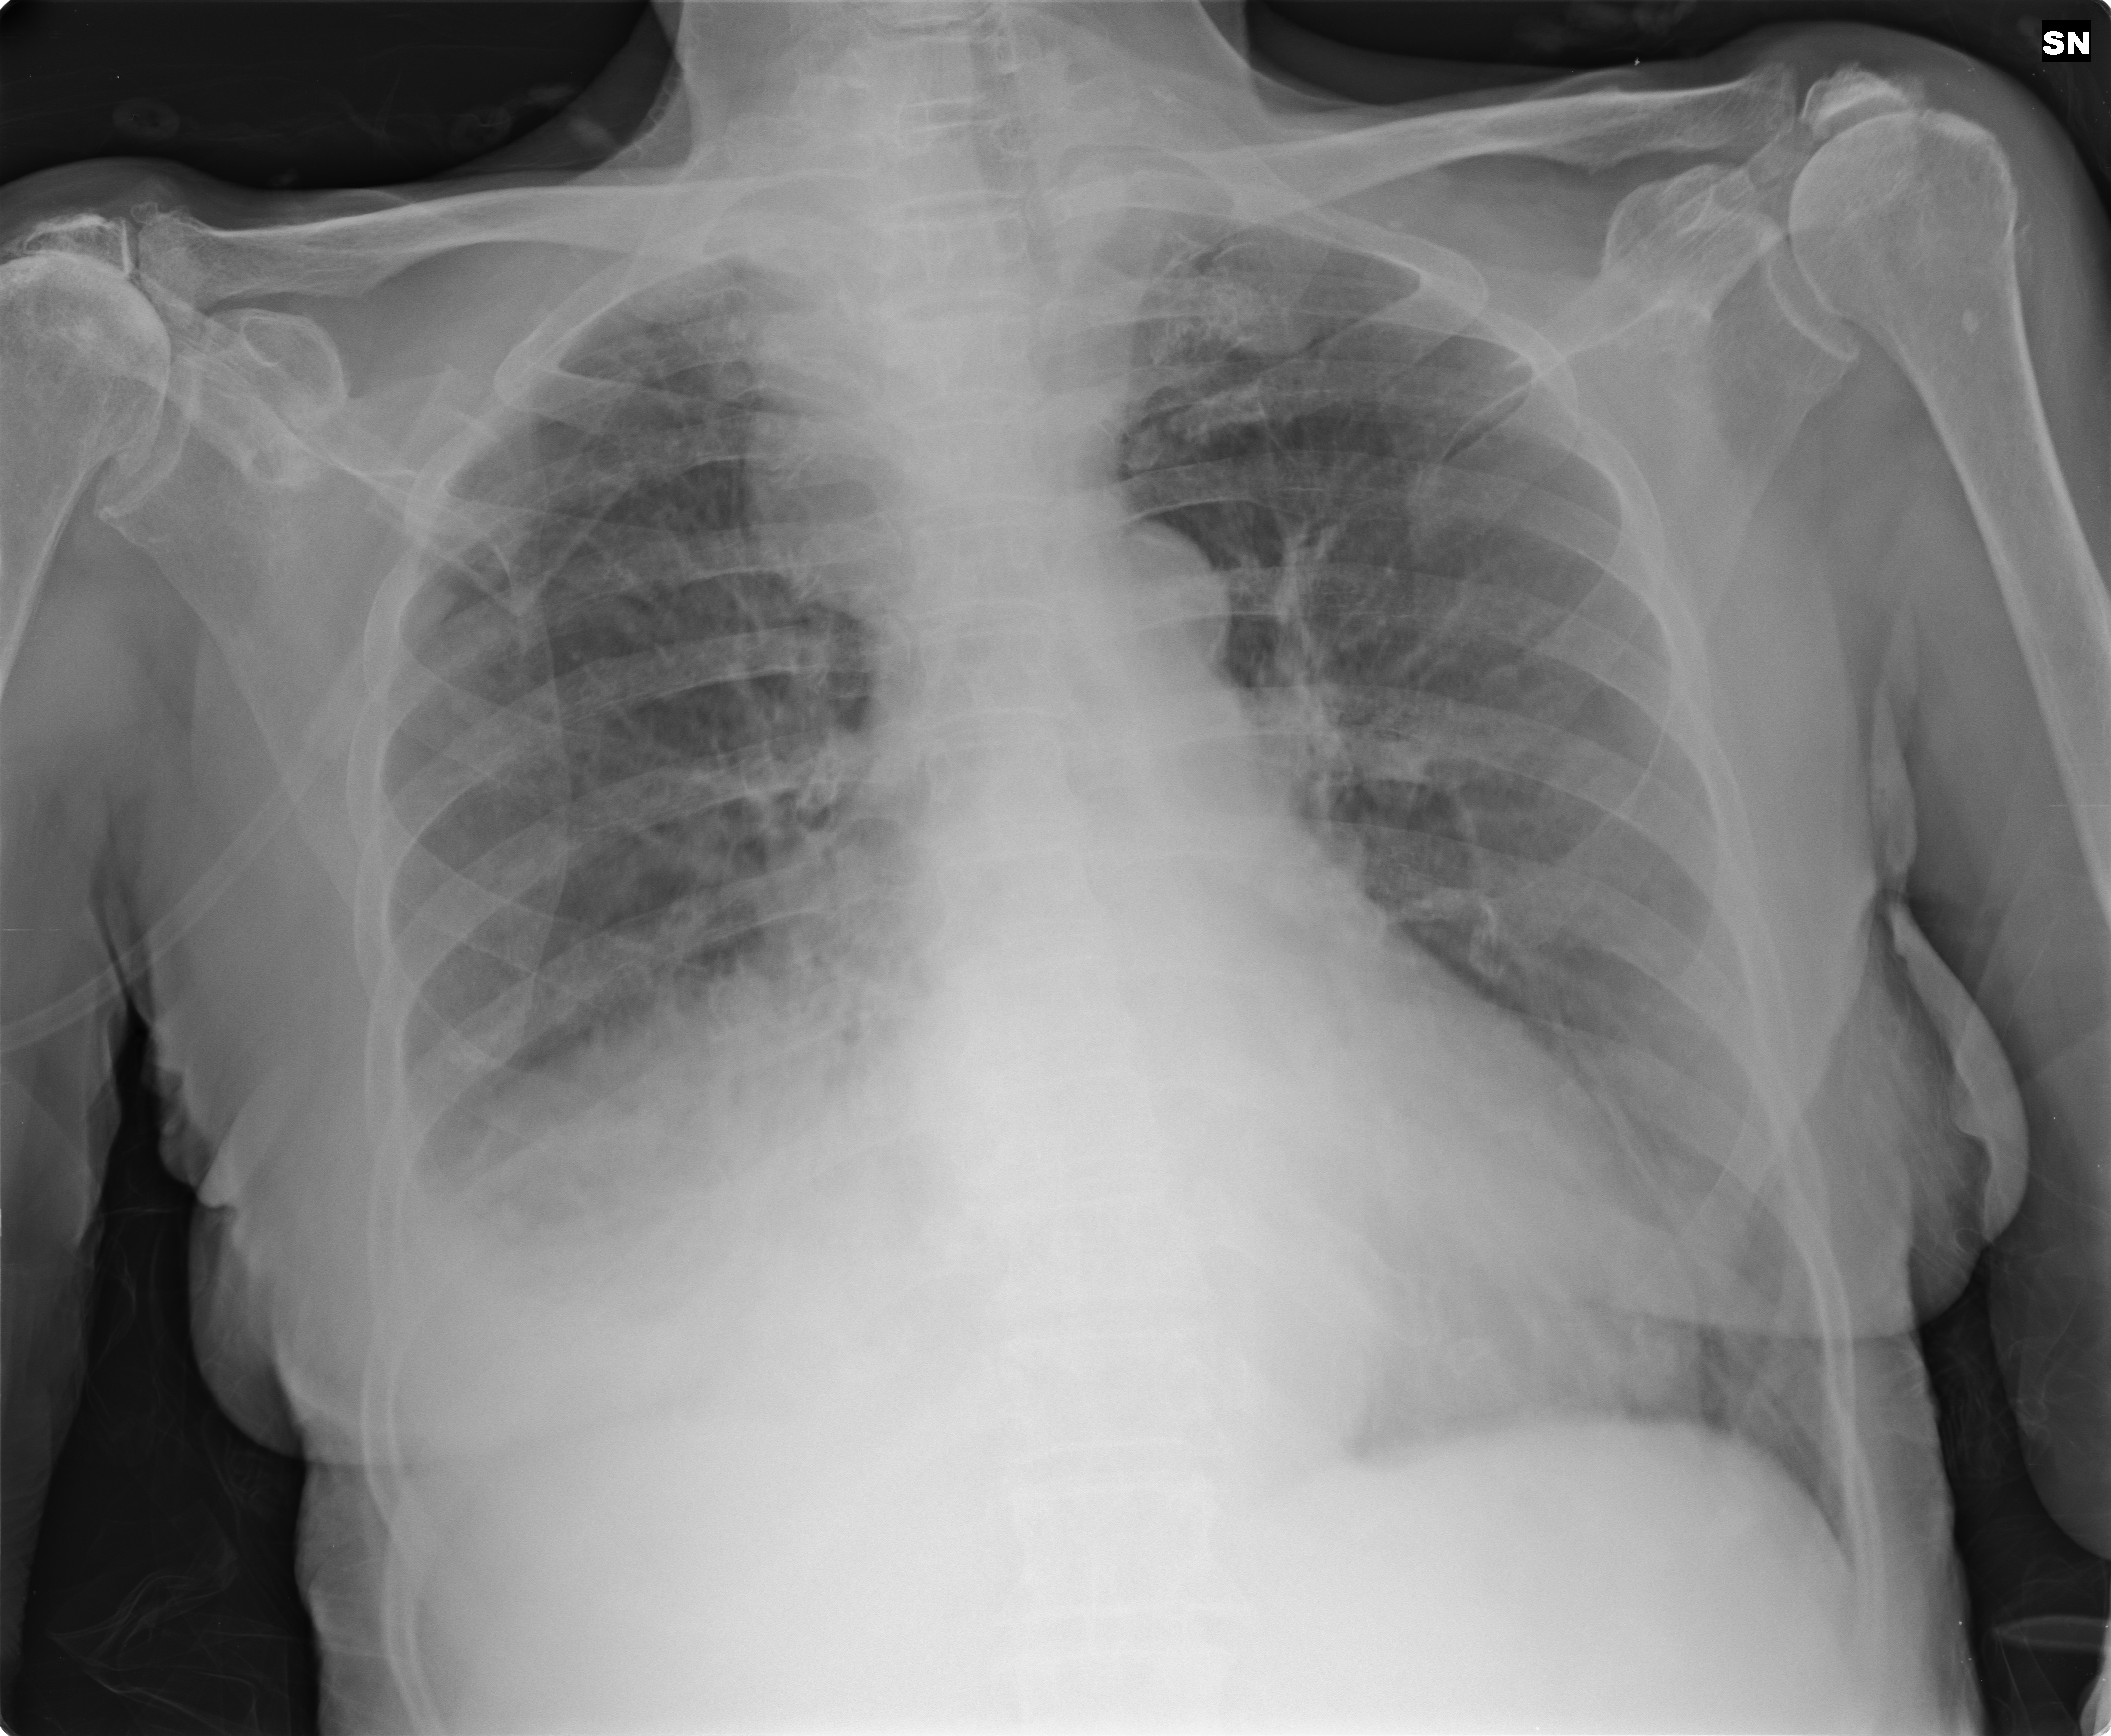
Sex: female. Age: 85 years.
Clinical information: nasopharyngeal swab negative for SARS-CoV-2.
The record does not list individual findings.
Chest X-ray.
The examination was labelled abnormal by radiologists.